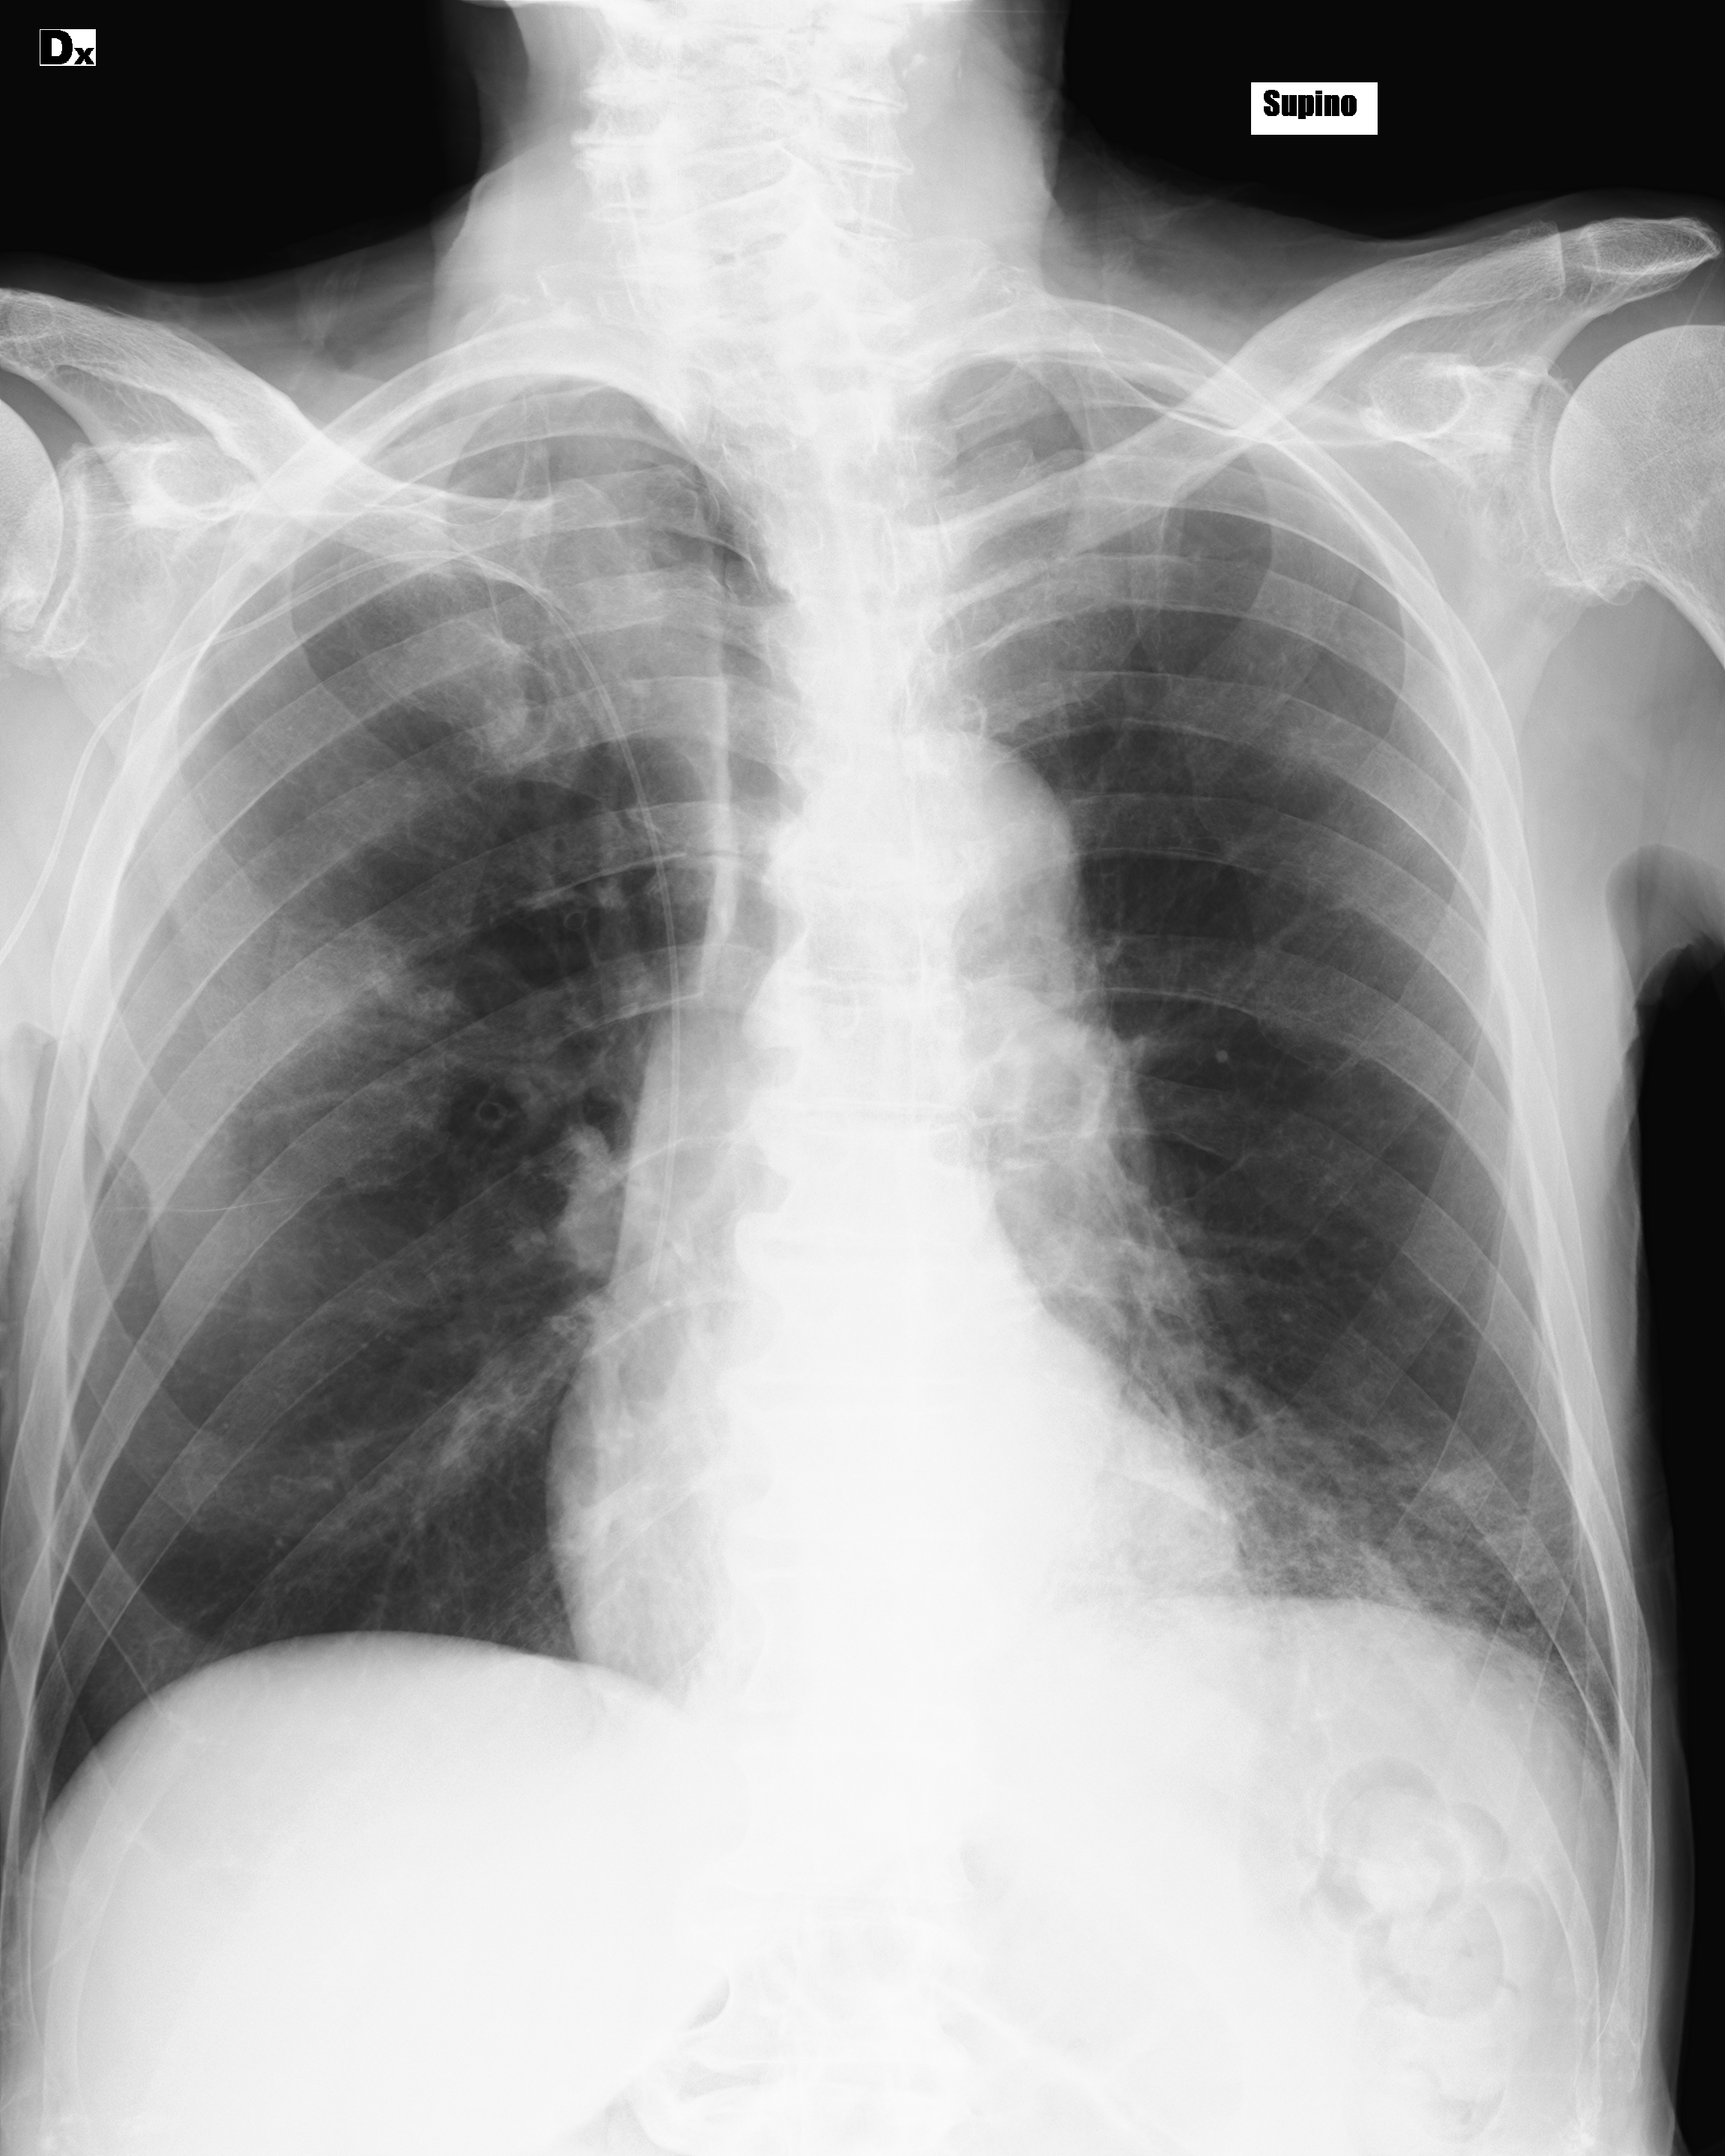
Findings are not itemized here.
This is a radiograph of the chest.
Laboratory testing of a nasopharyngeal swab was positive for SARS-CoV-2.